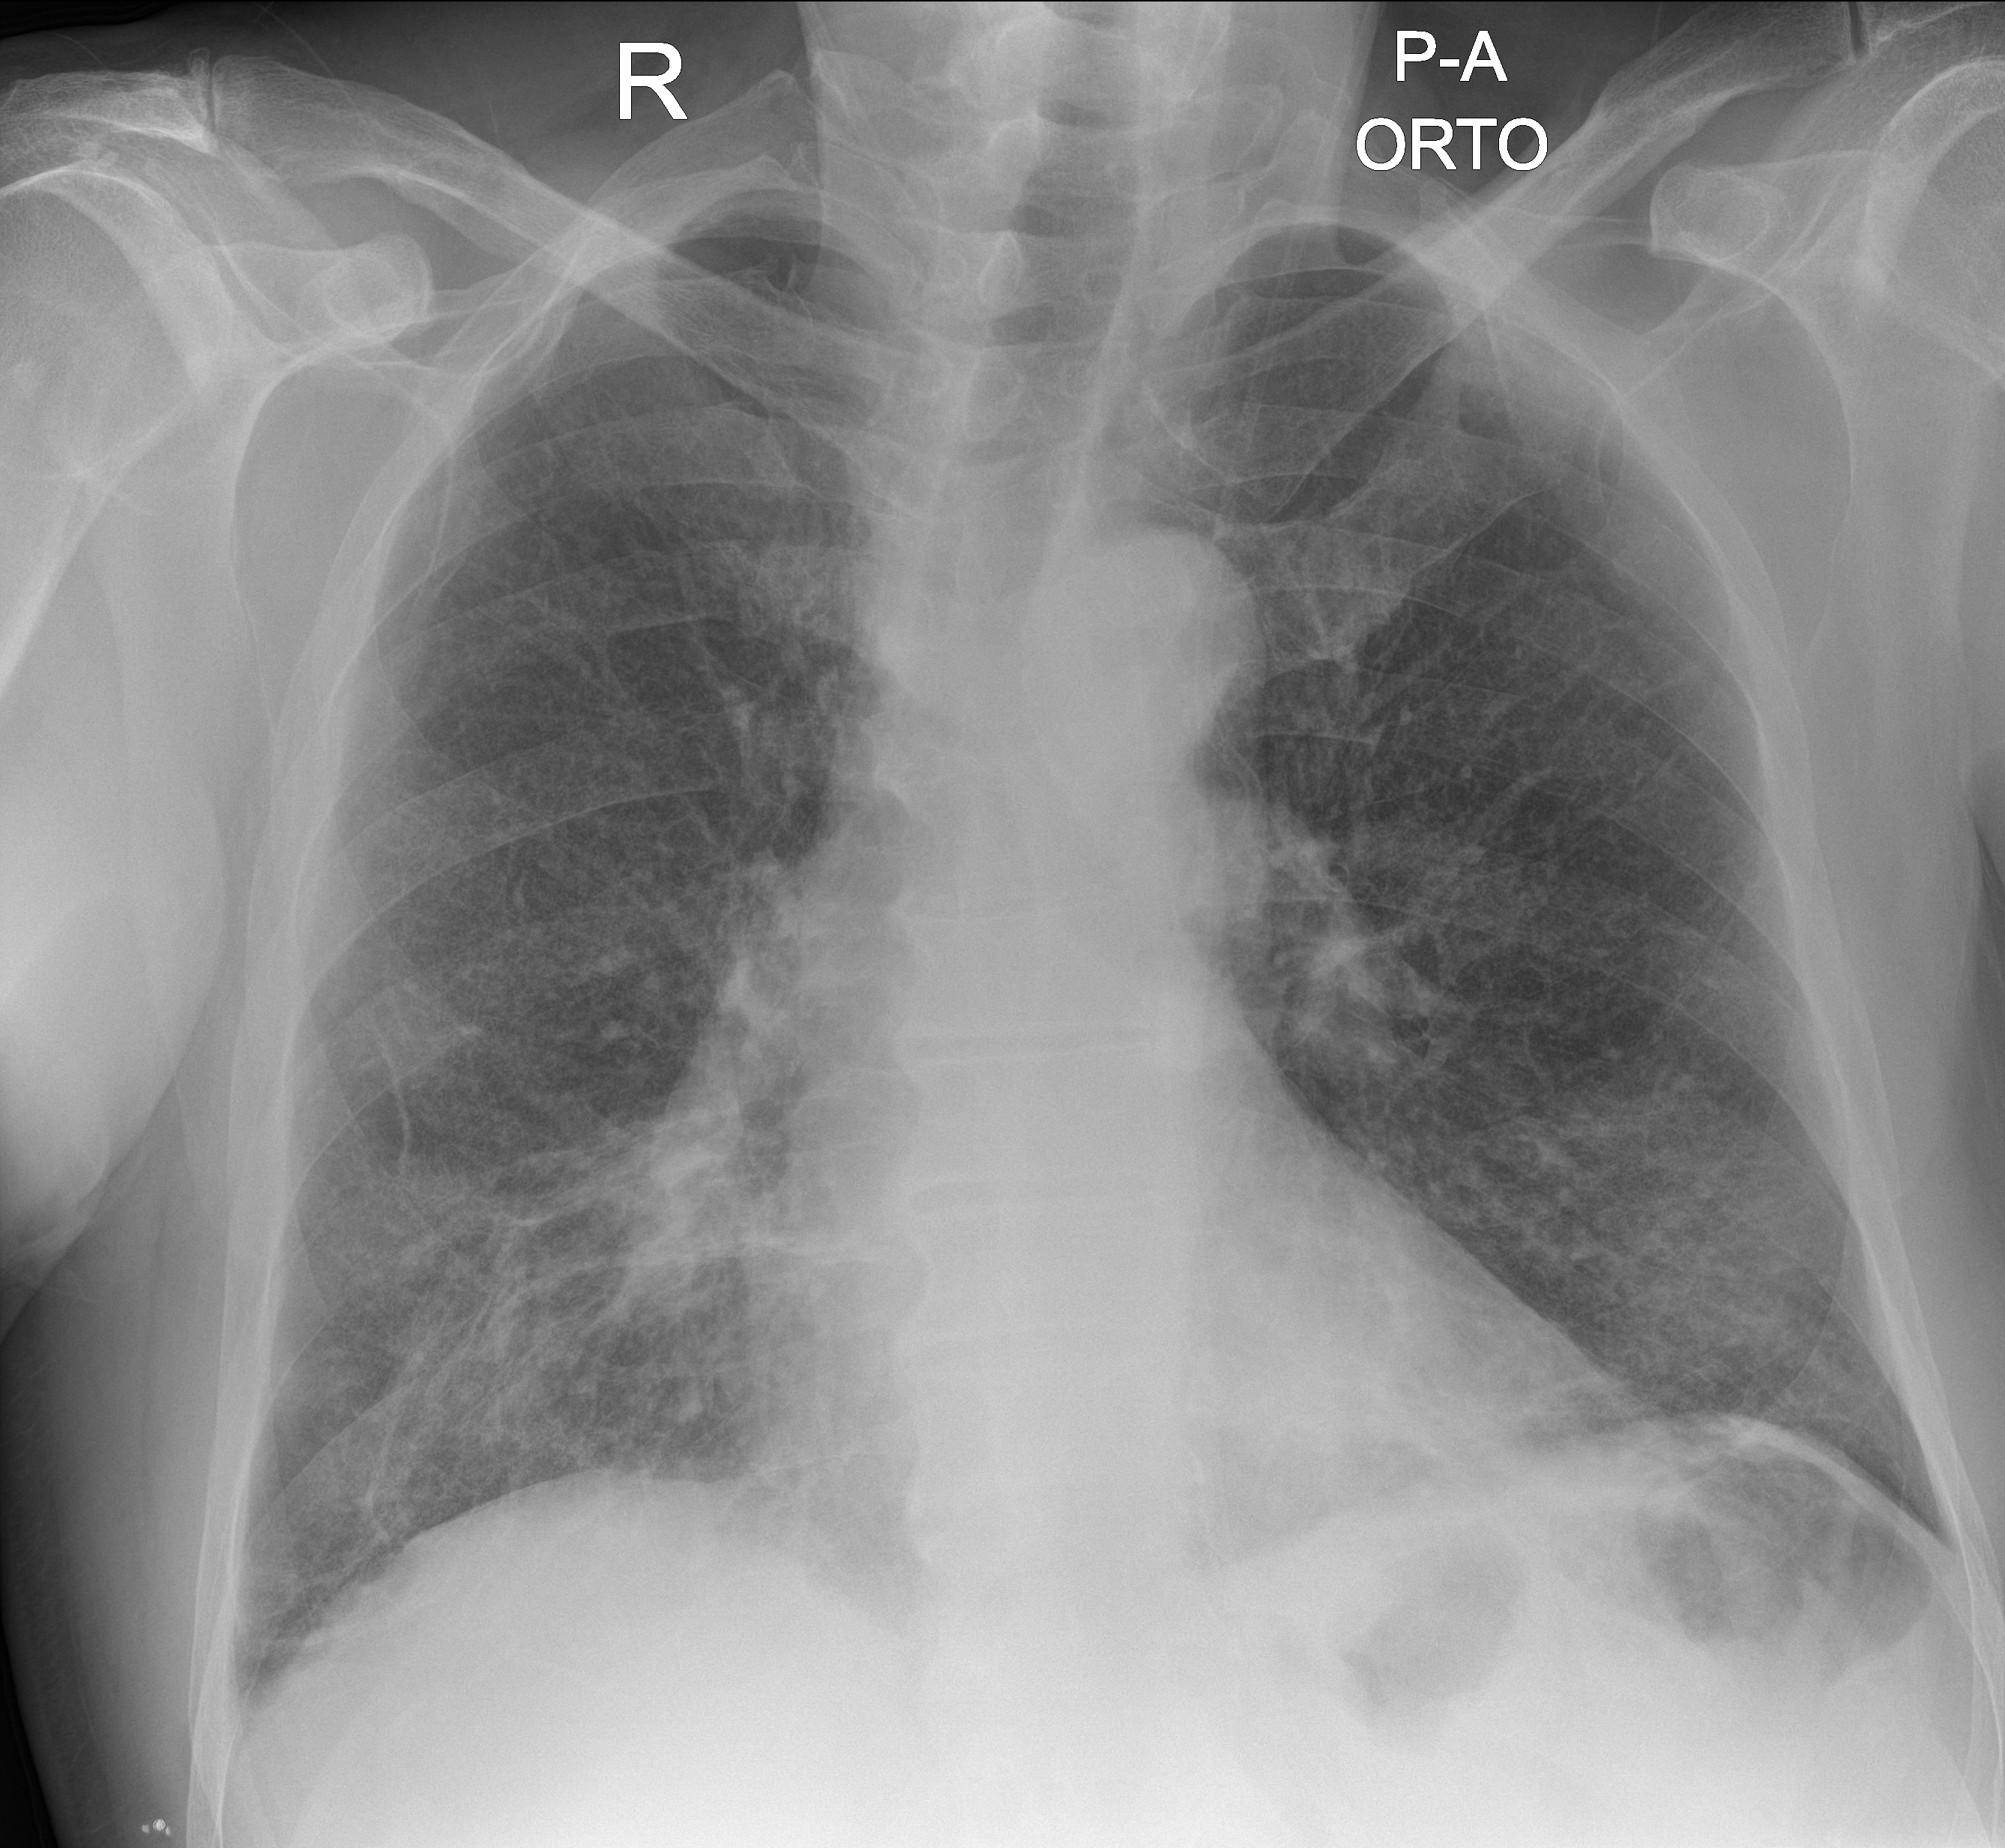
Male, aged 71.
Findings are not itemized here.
Examination: chest radiograph, single PA (posteroanterior) view.
A nasopharyngeal swab confirmed SARS-CoV-2 infection in this patient.